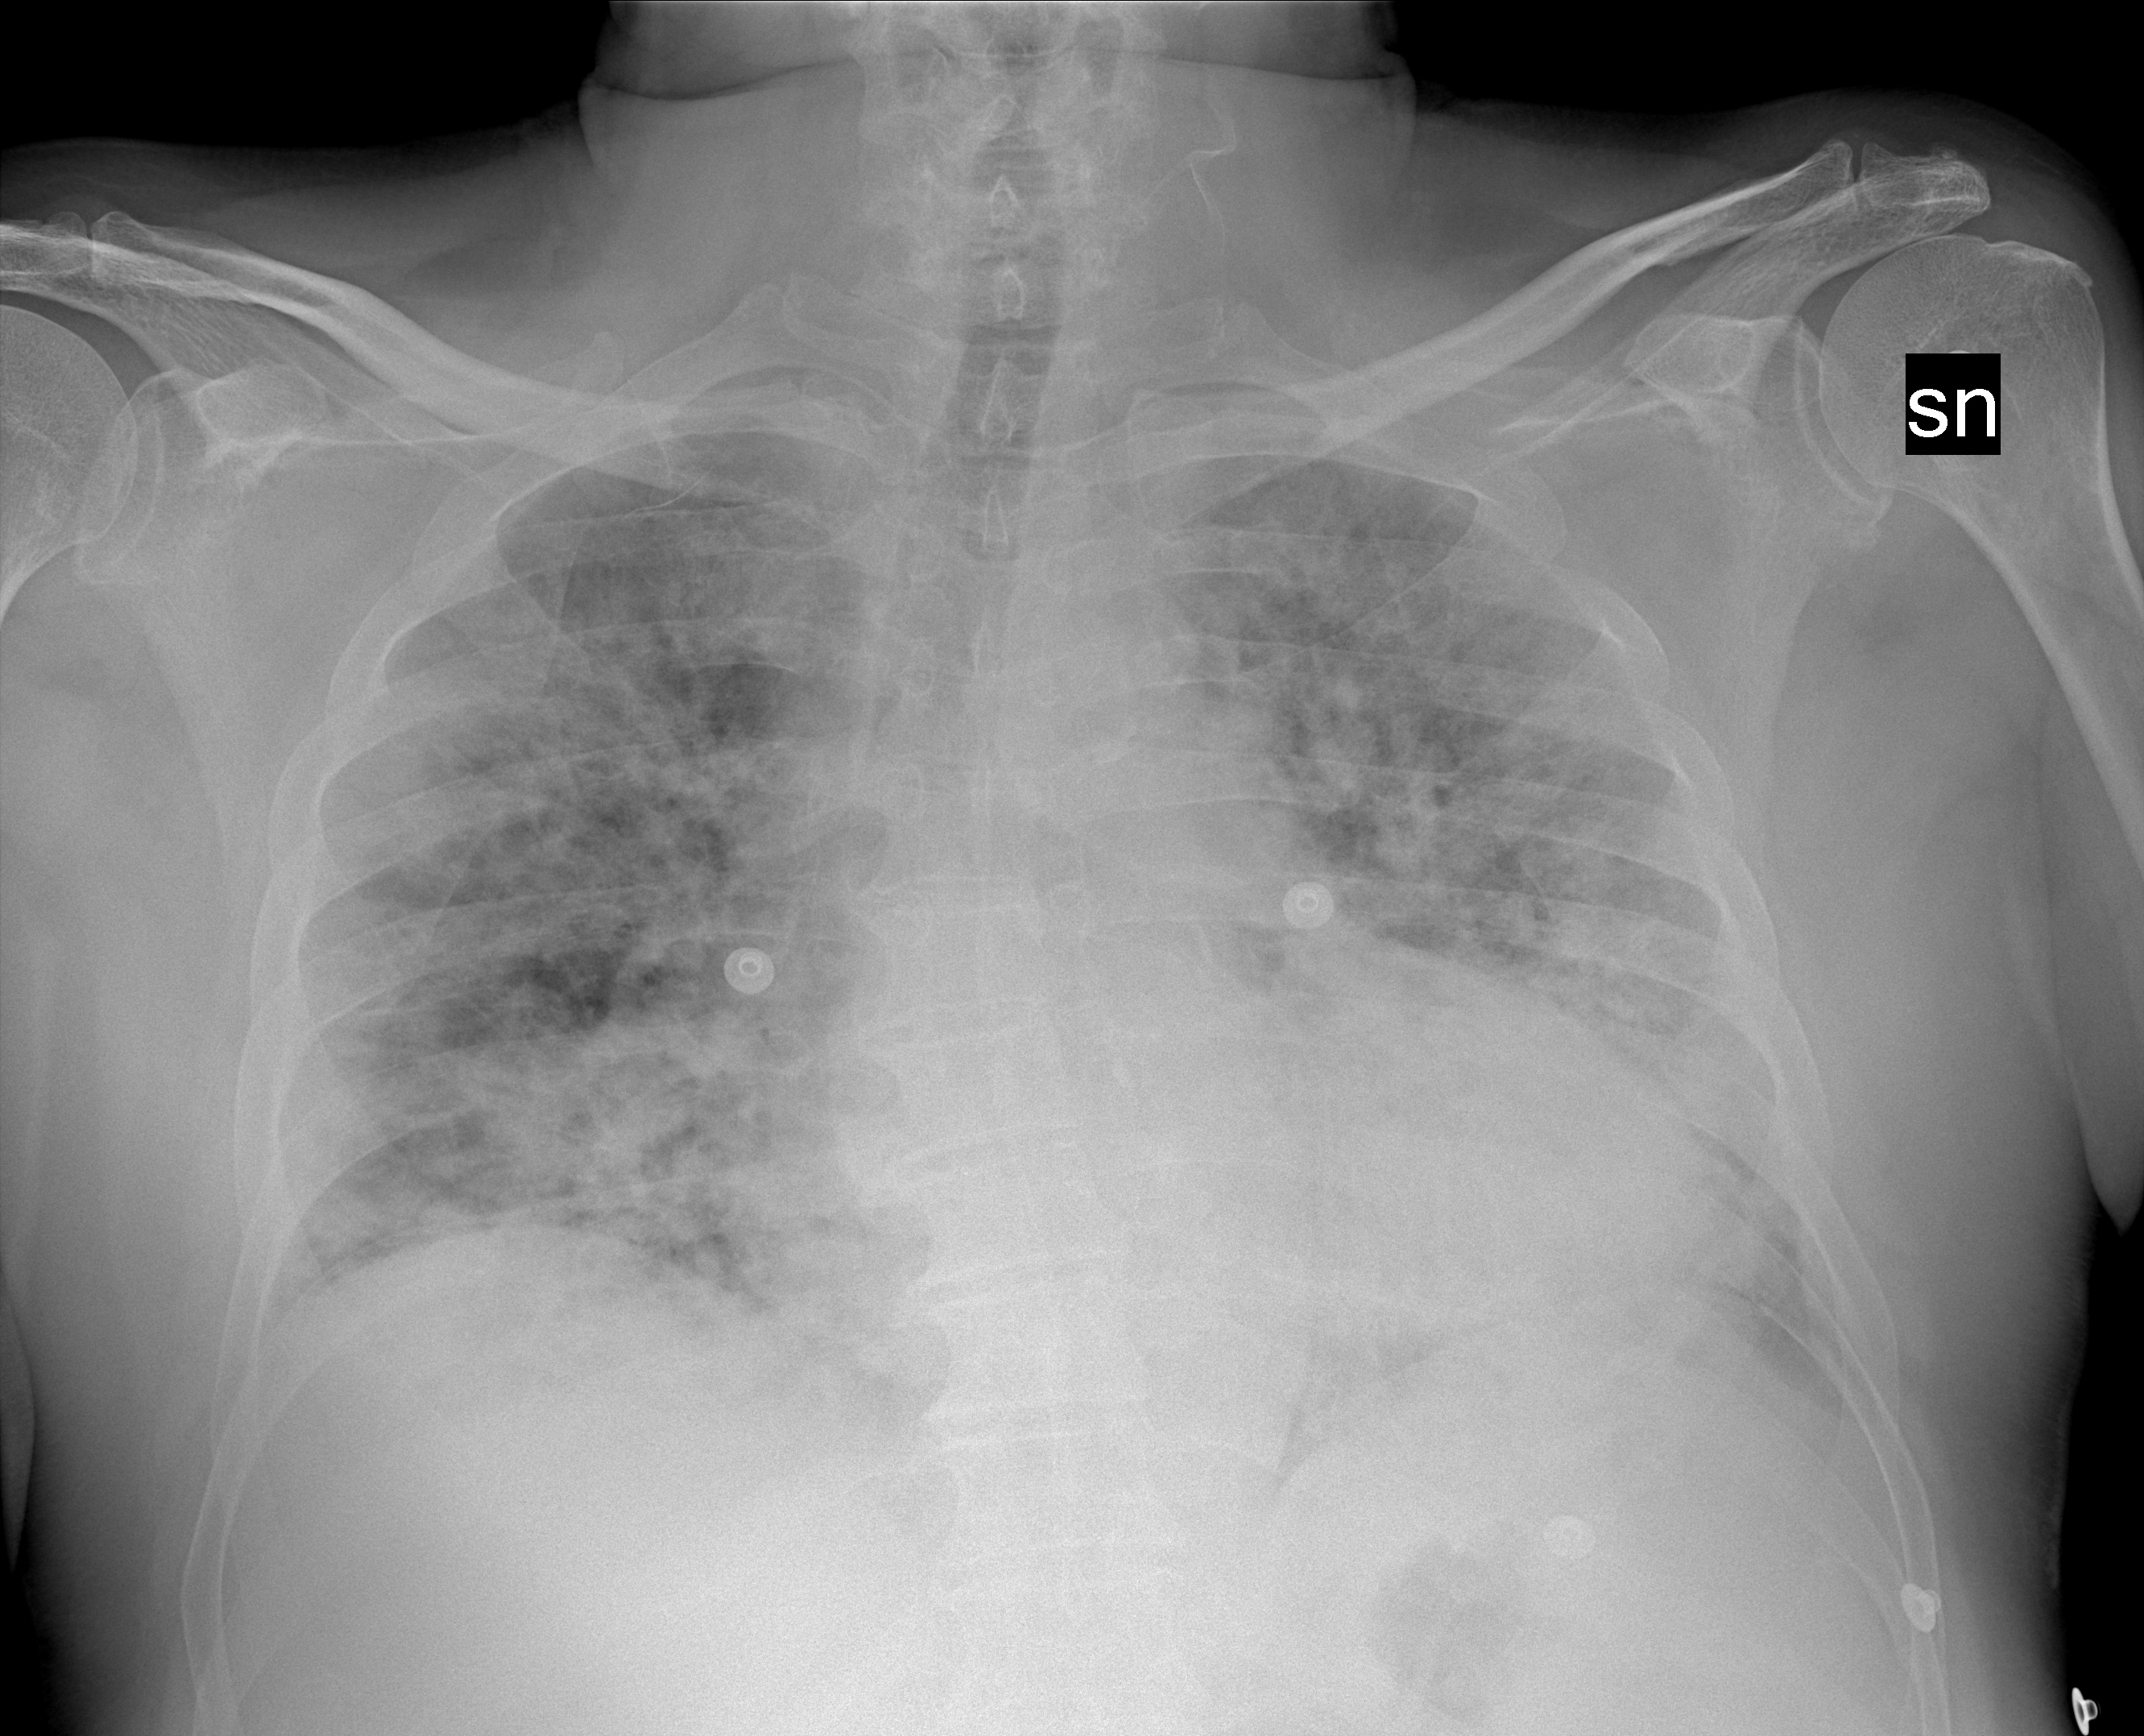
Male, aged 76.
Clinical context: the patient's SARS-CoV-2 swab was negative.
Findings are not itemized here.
Chest X-ray, AP projection.
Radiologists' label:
Abnormal finding present.